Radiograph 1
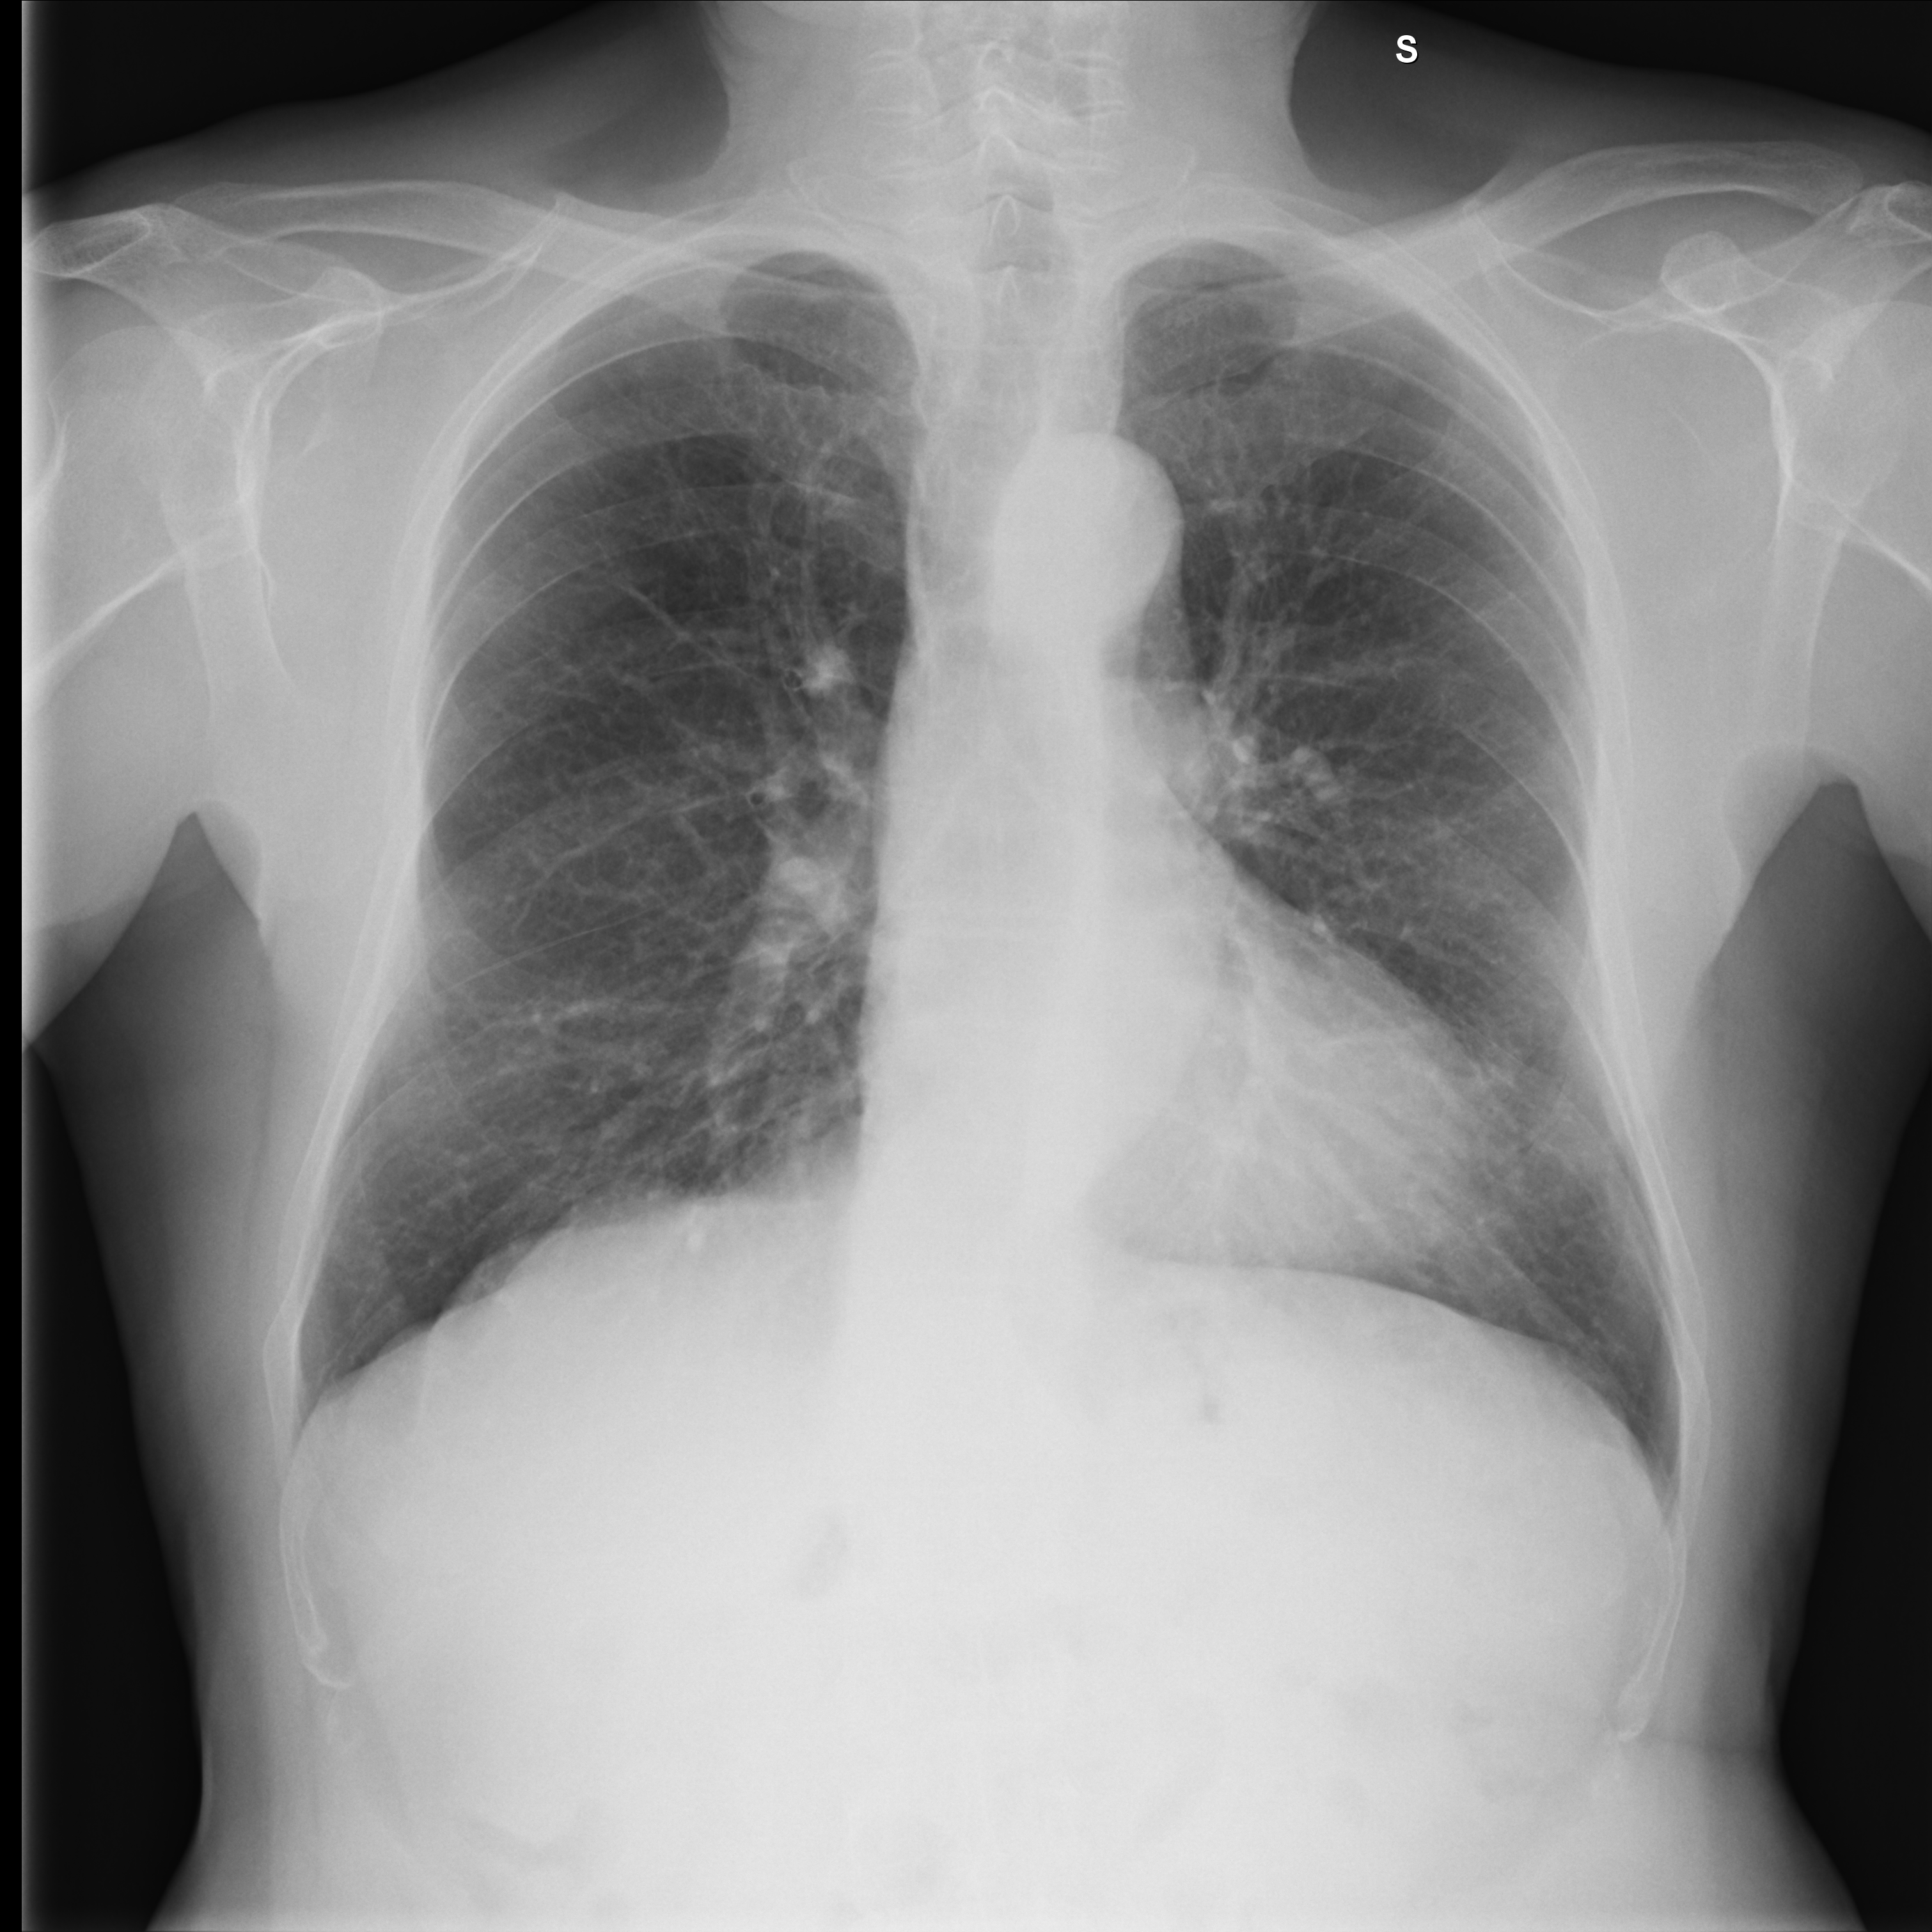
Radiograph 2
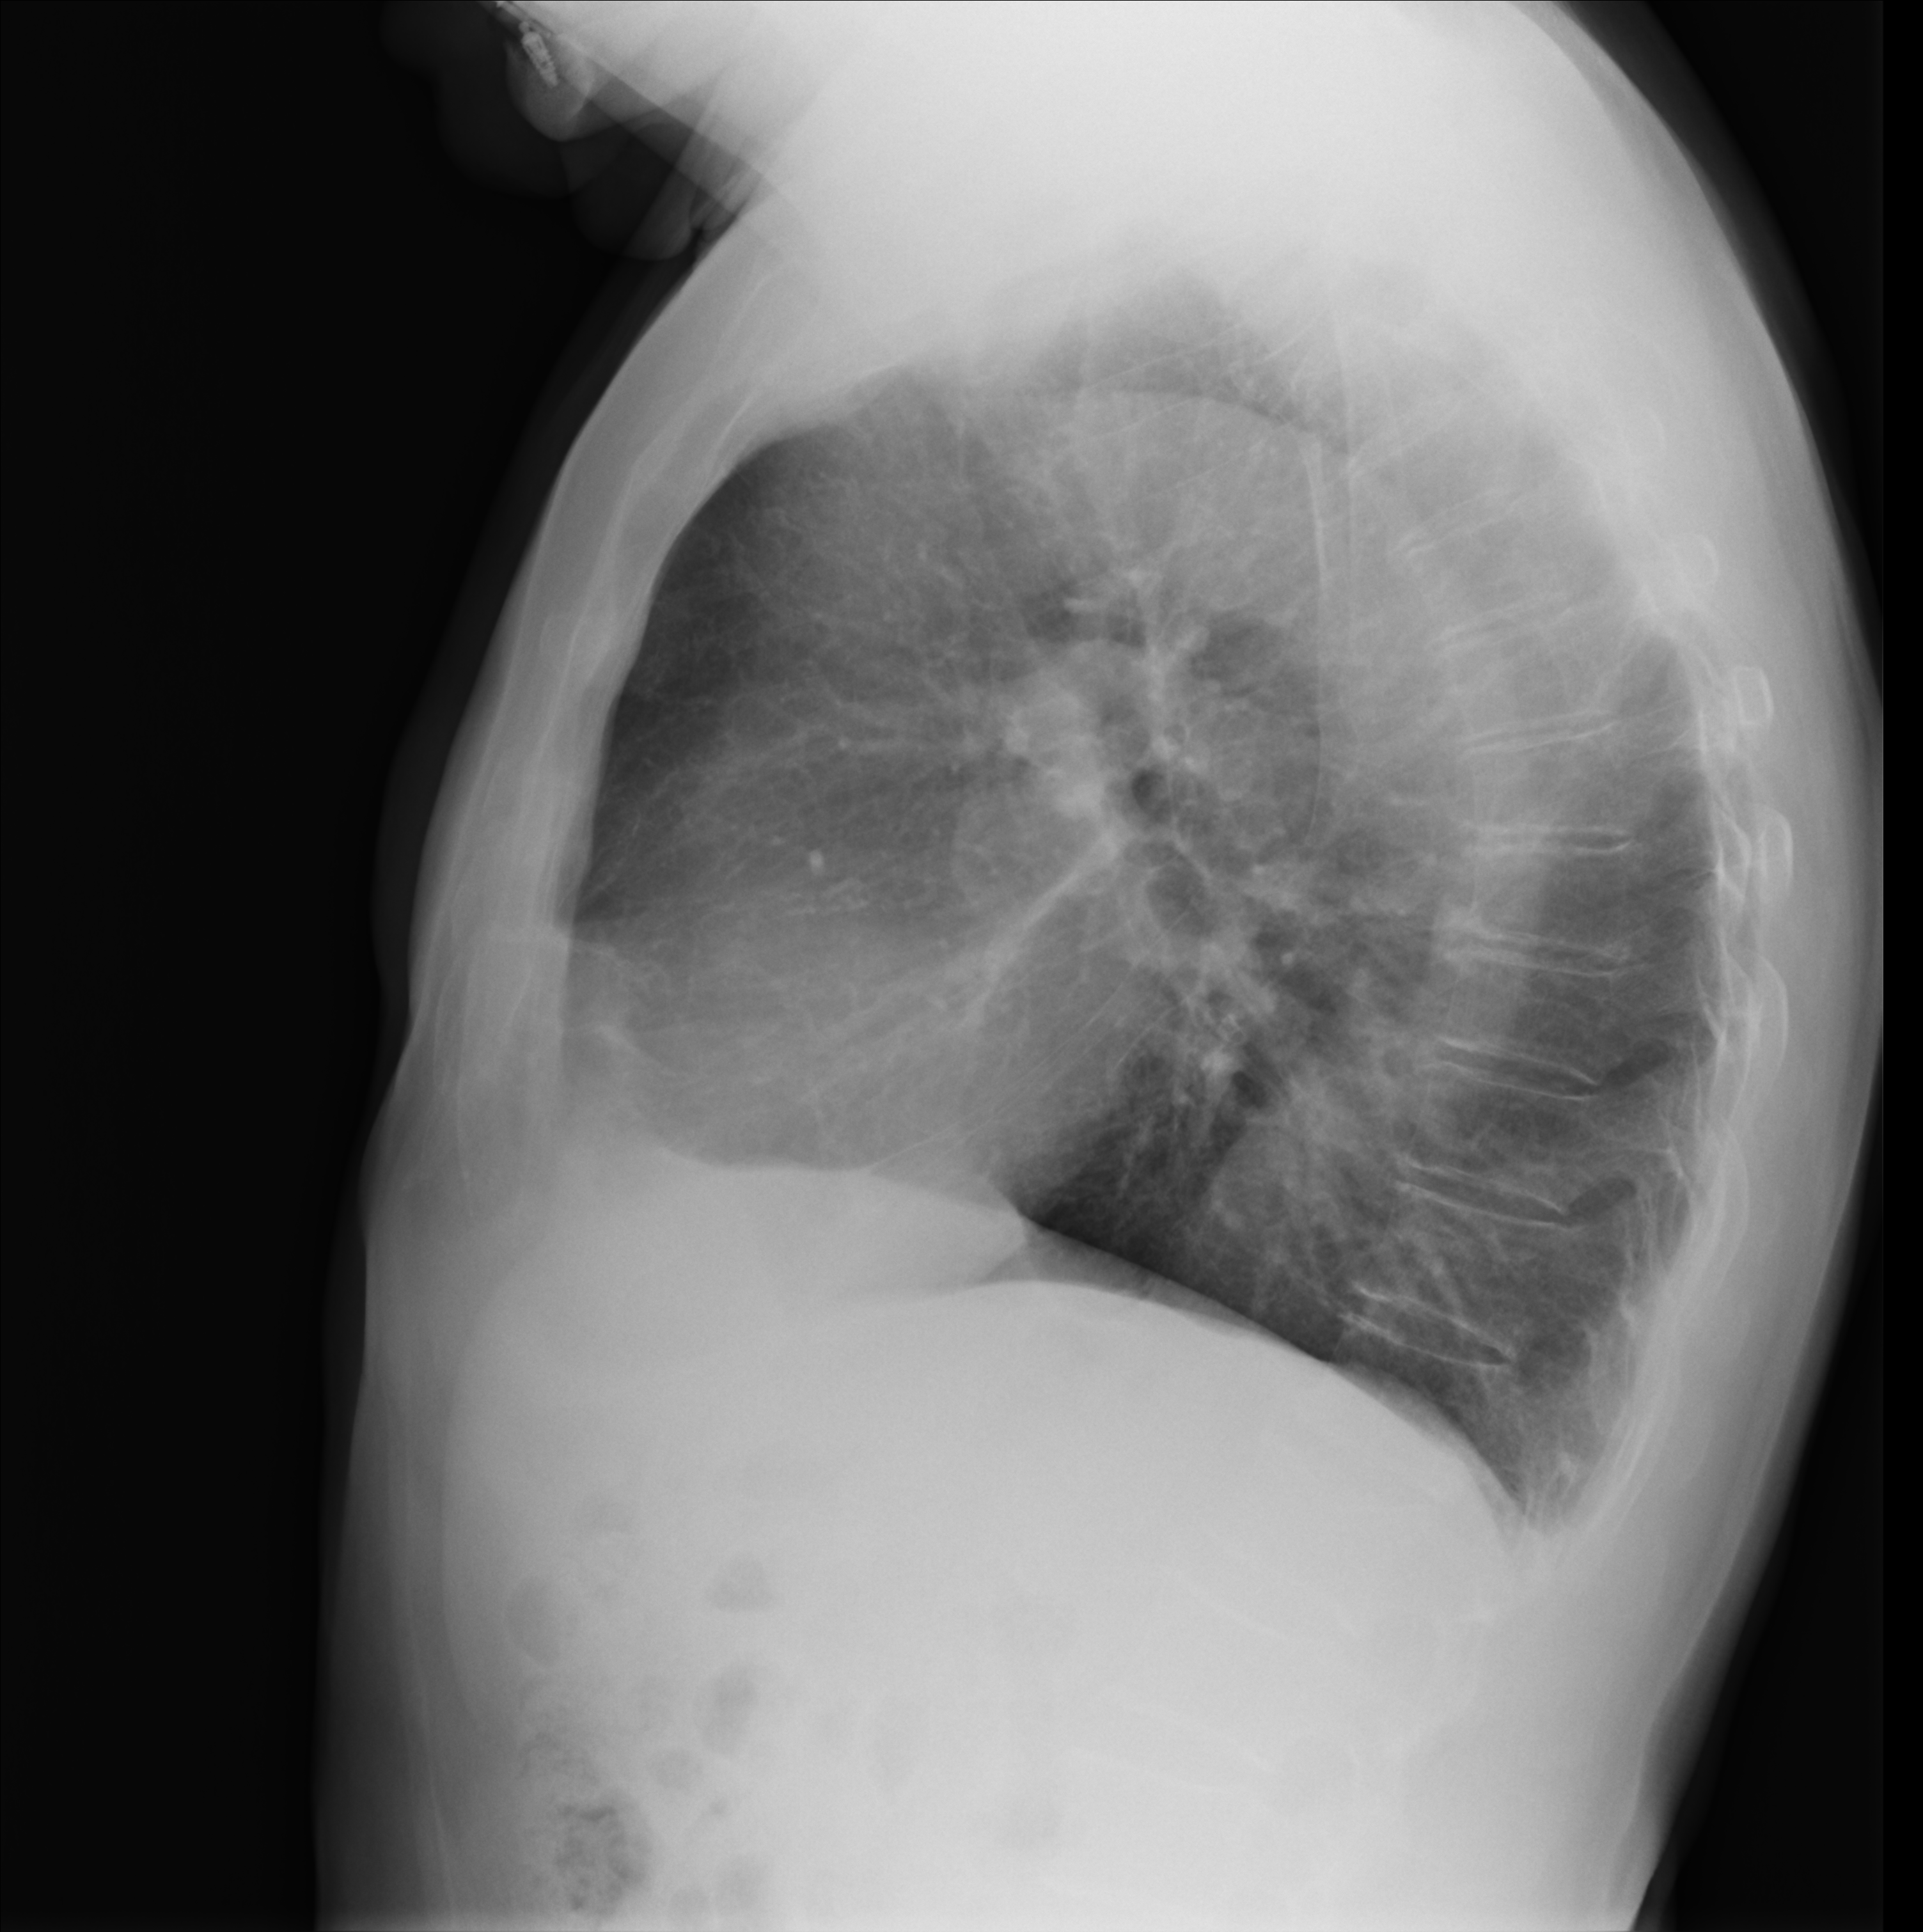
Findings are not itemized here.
Study: chest X-ray
View: PA (Radiograph 1), lateral (Radiograph 2)
SARS-CoV-2 swab result: negative
Finding label: radiological finding recorded